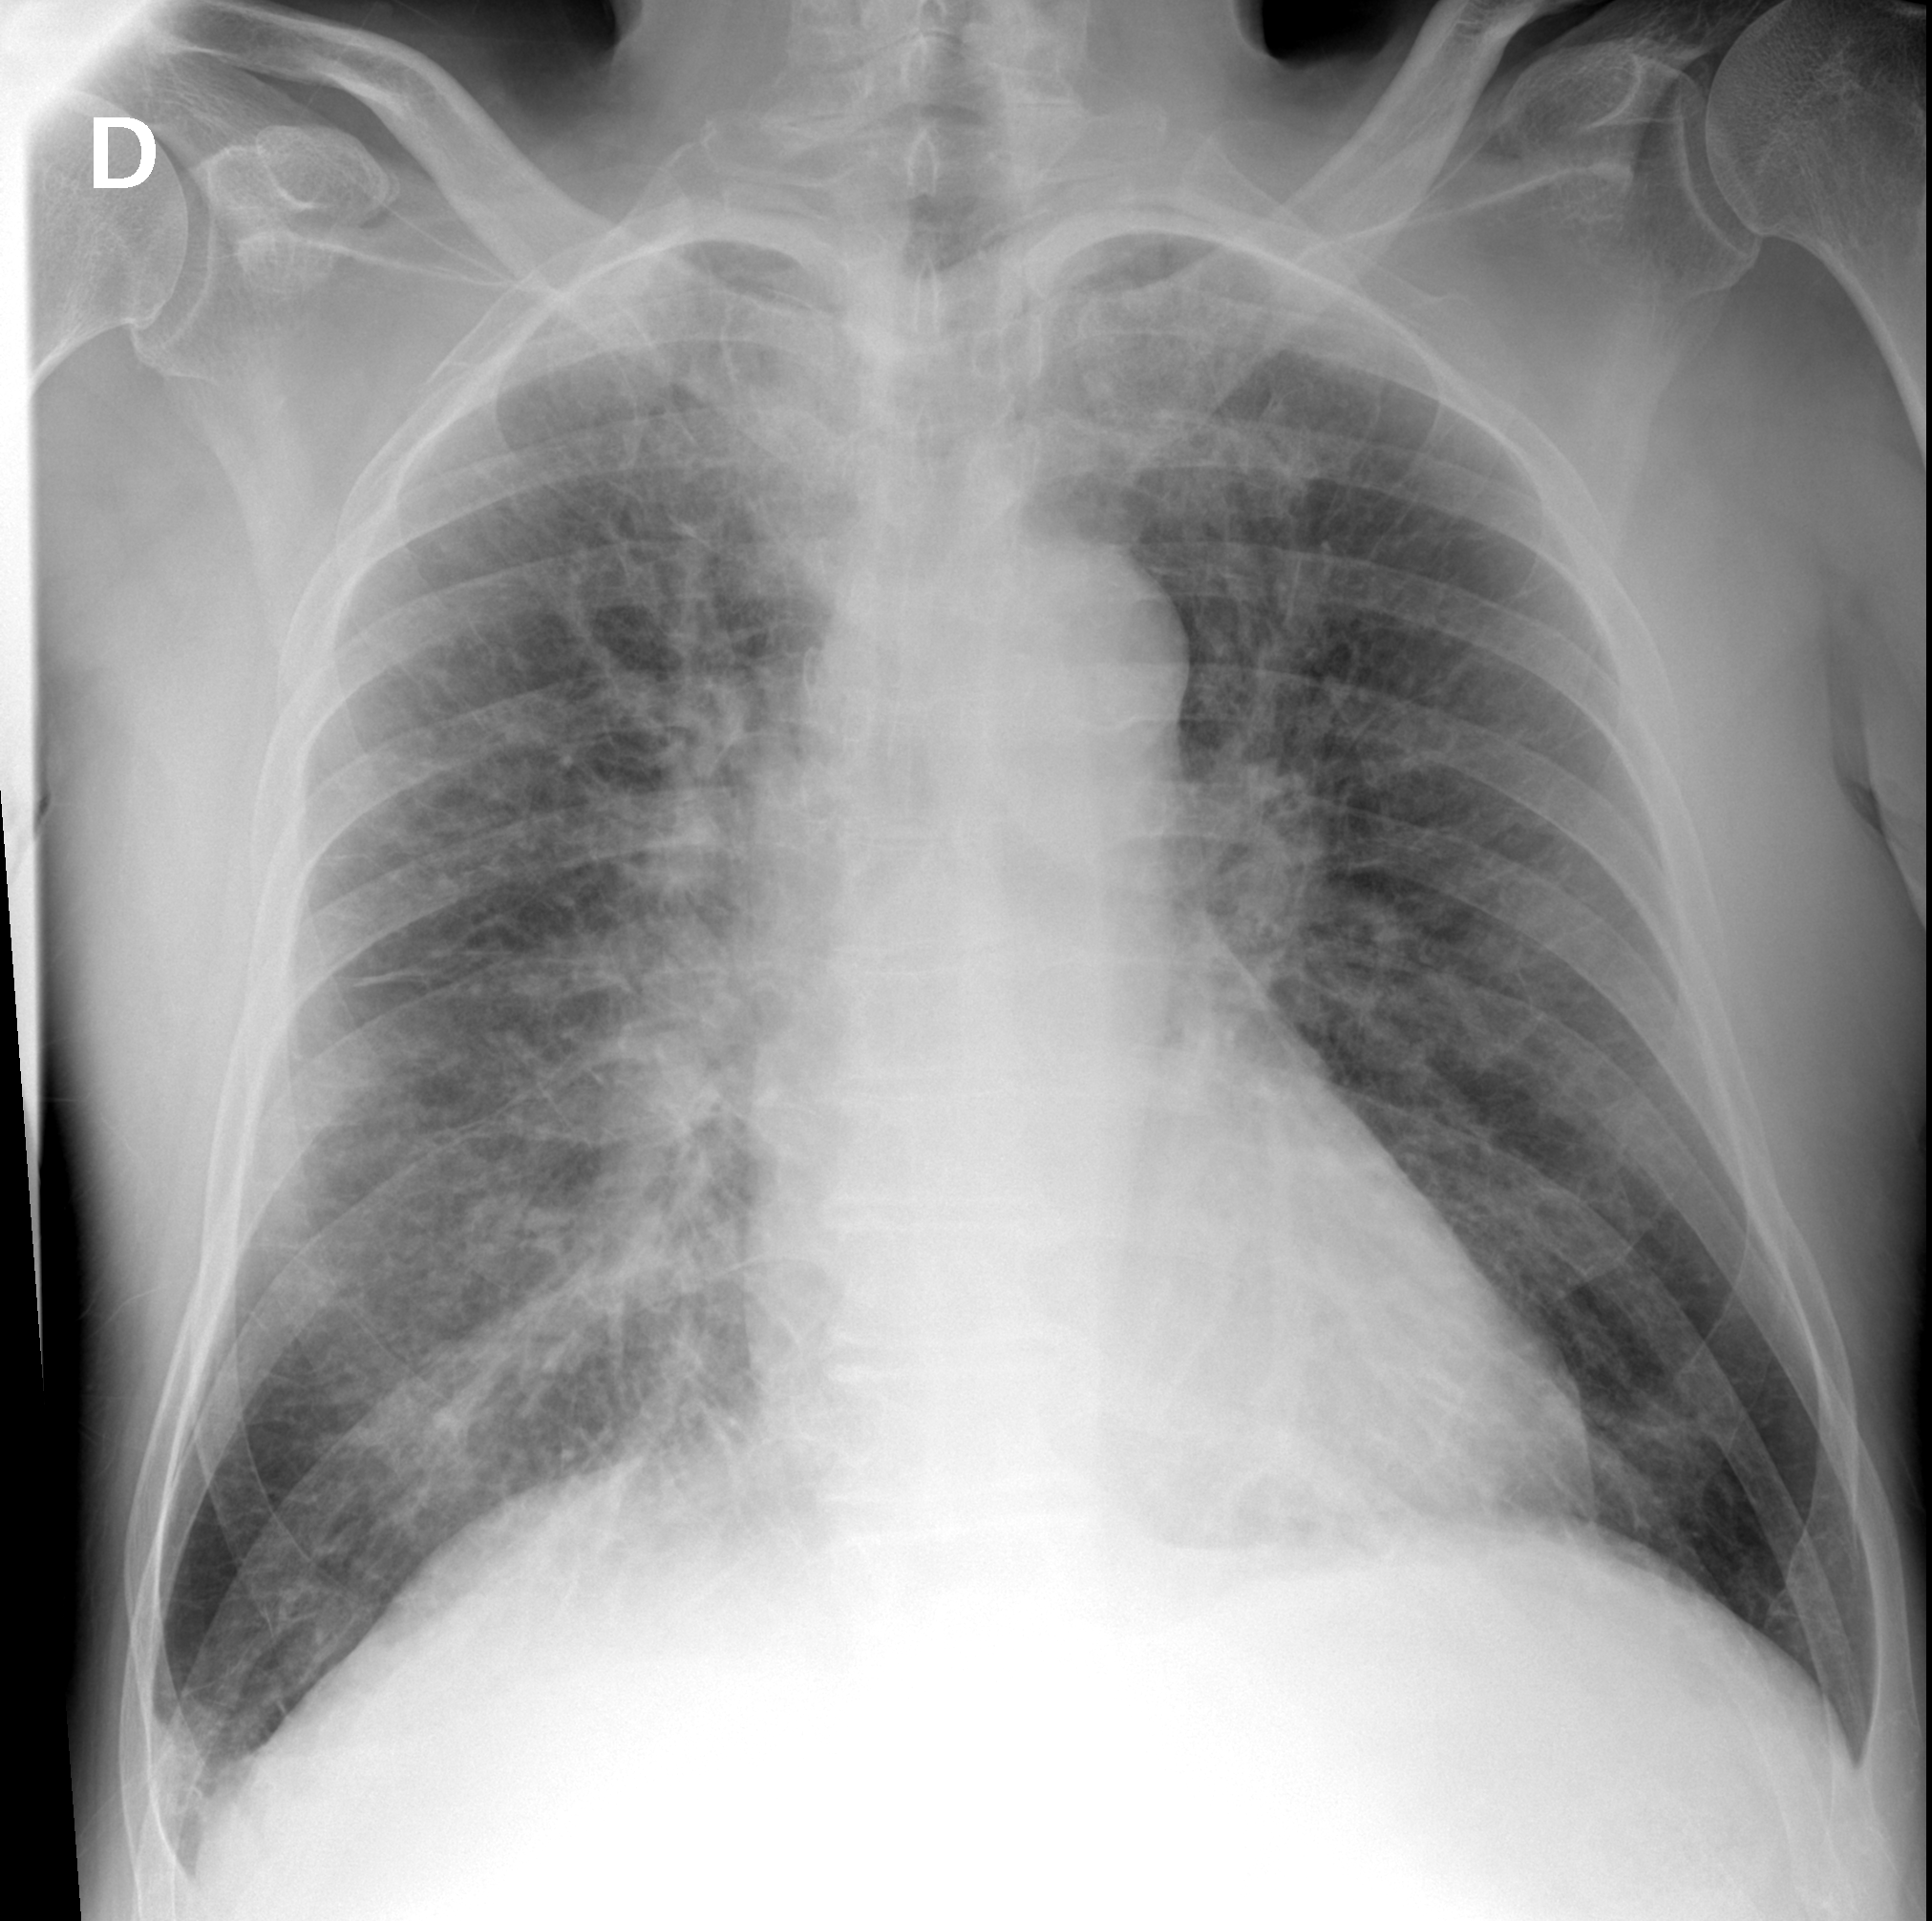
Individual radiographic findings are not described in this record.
Examination: chest radiograph.
SARS-CoV-2 swab:
Positive (virus detected).